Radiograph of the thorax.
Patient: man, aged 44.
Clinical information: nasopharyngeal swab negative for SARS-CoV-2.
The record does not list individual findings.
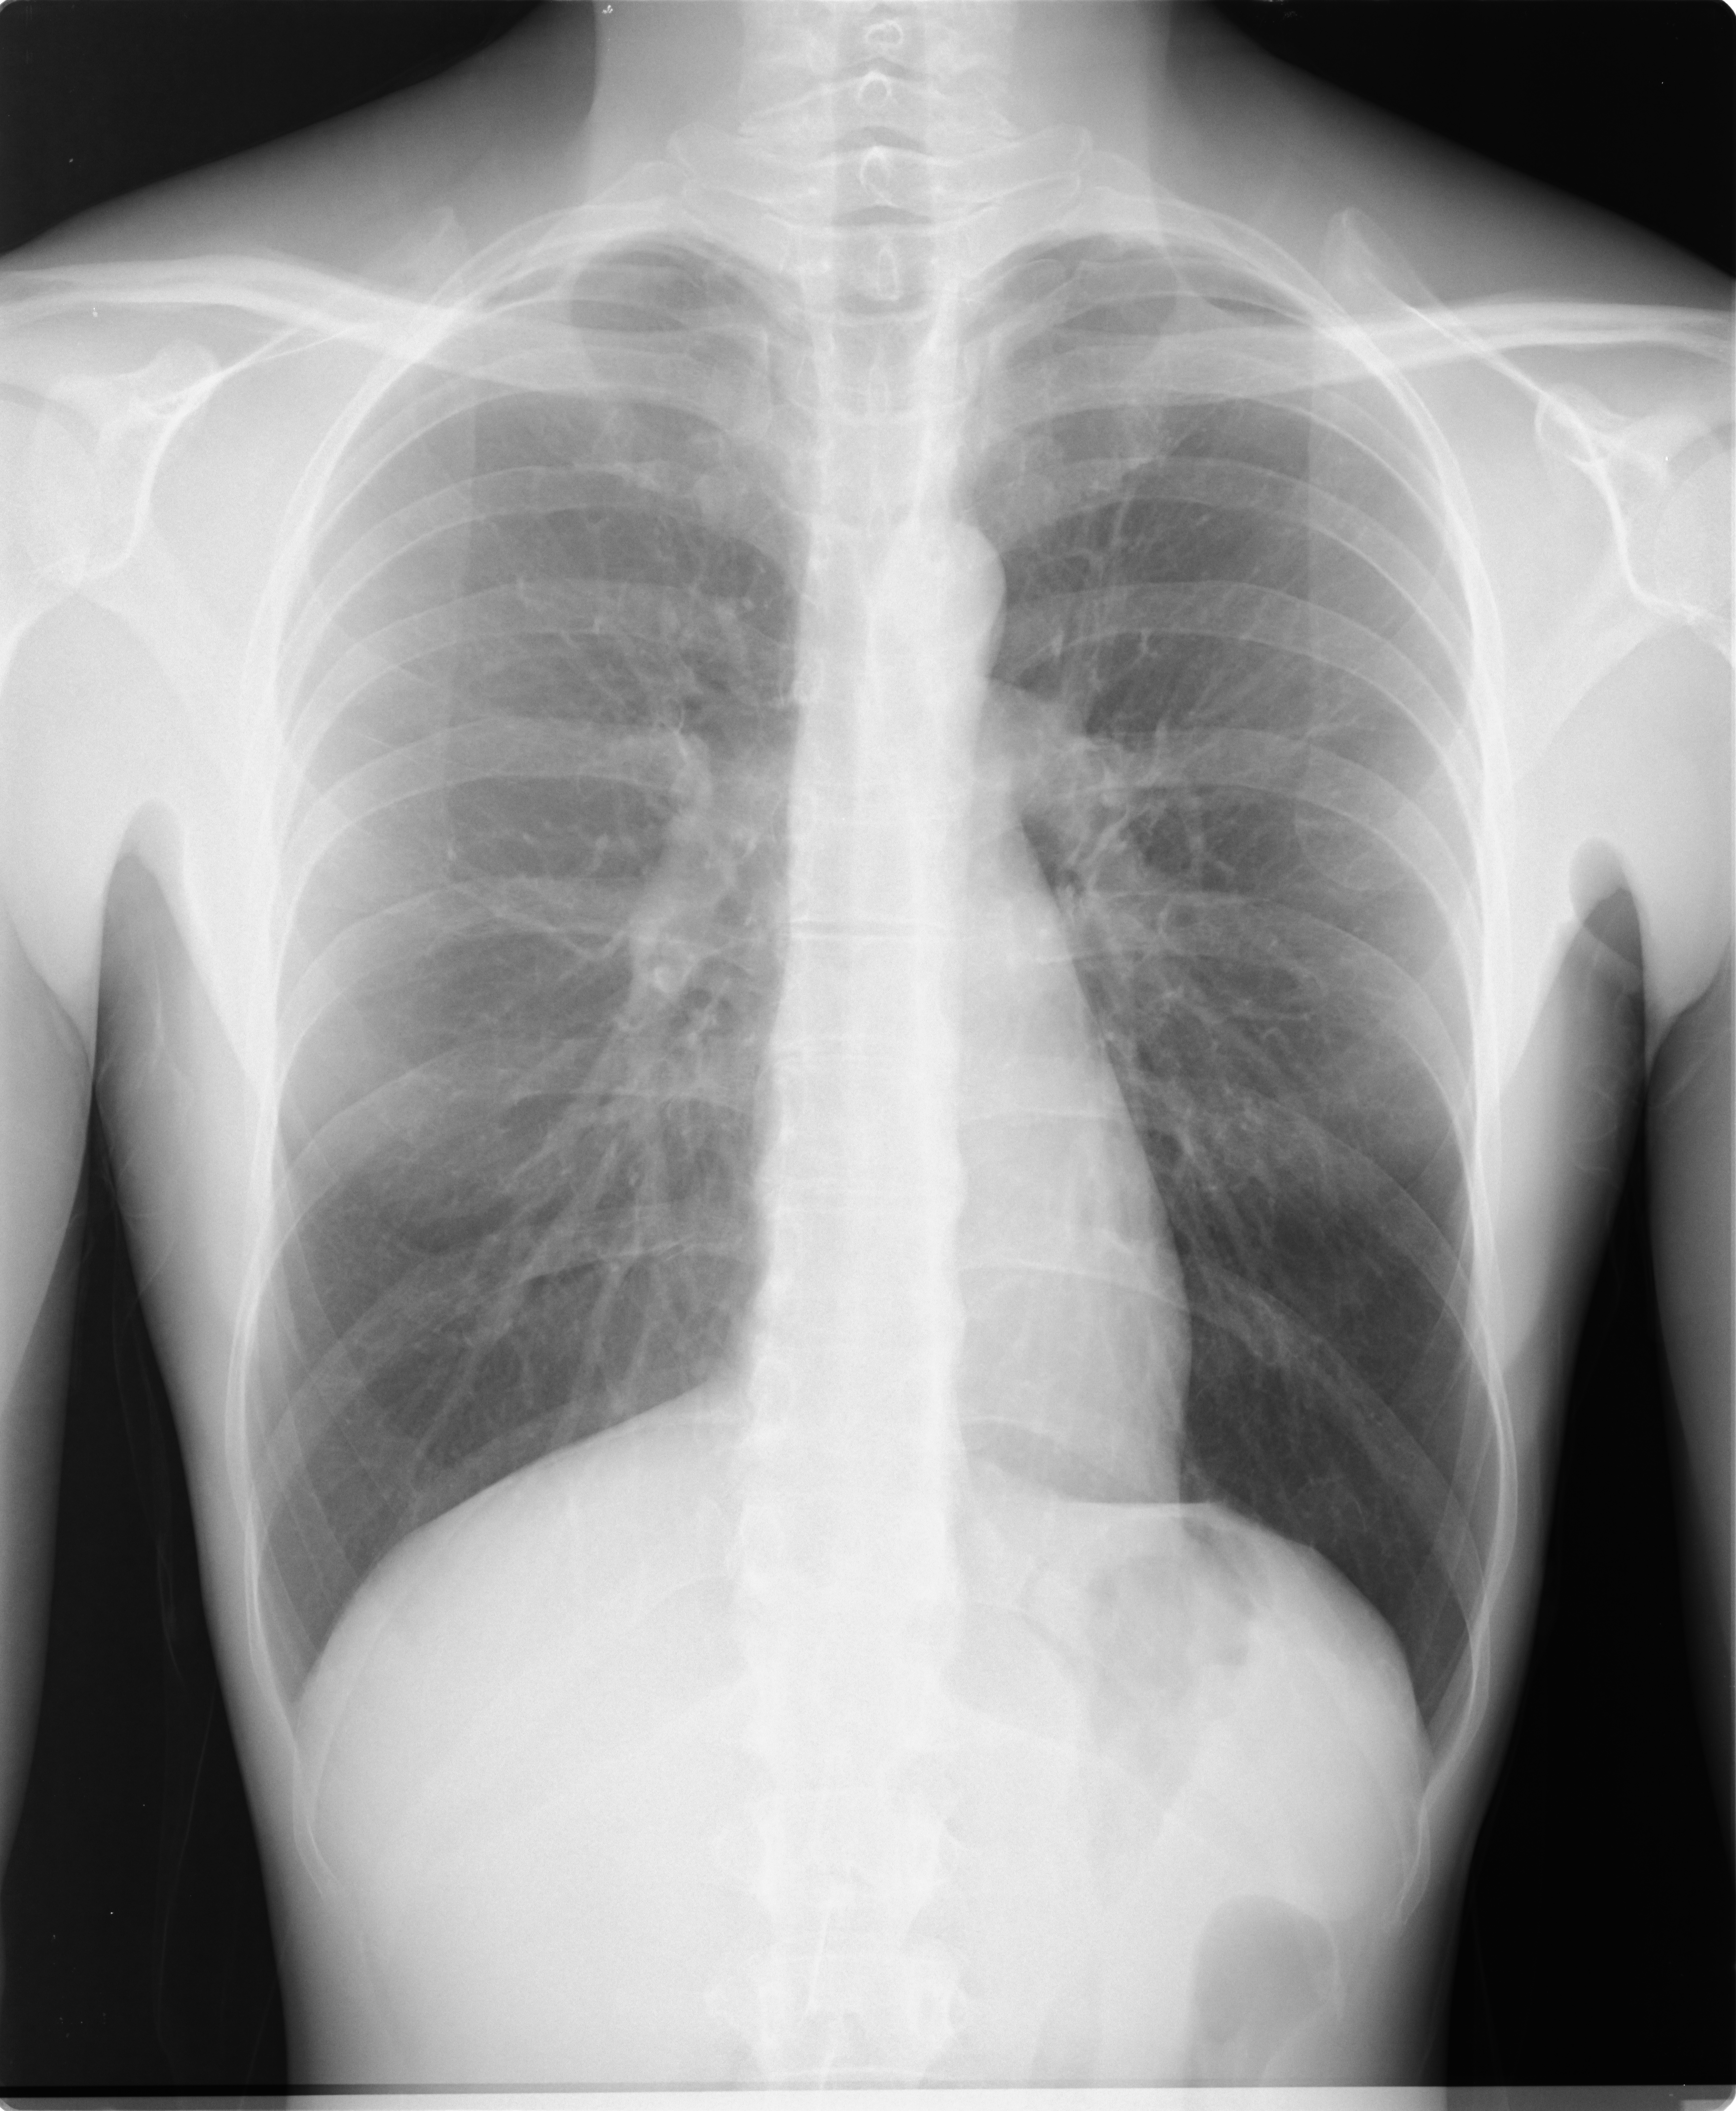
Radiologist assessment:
No apparent lung abnormality.